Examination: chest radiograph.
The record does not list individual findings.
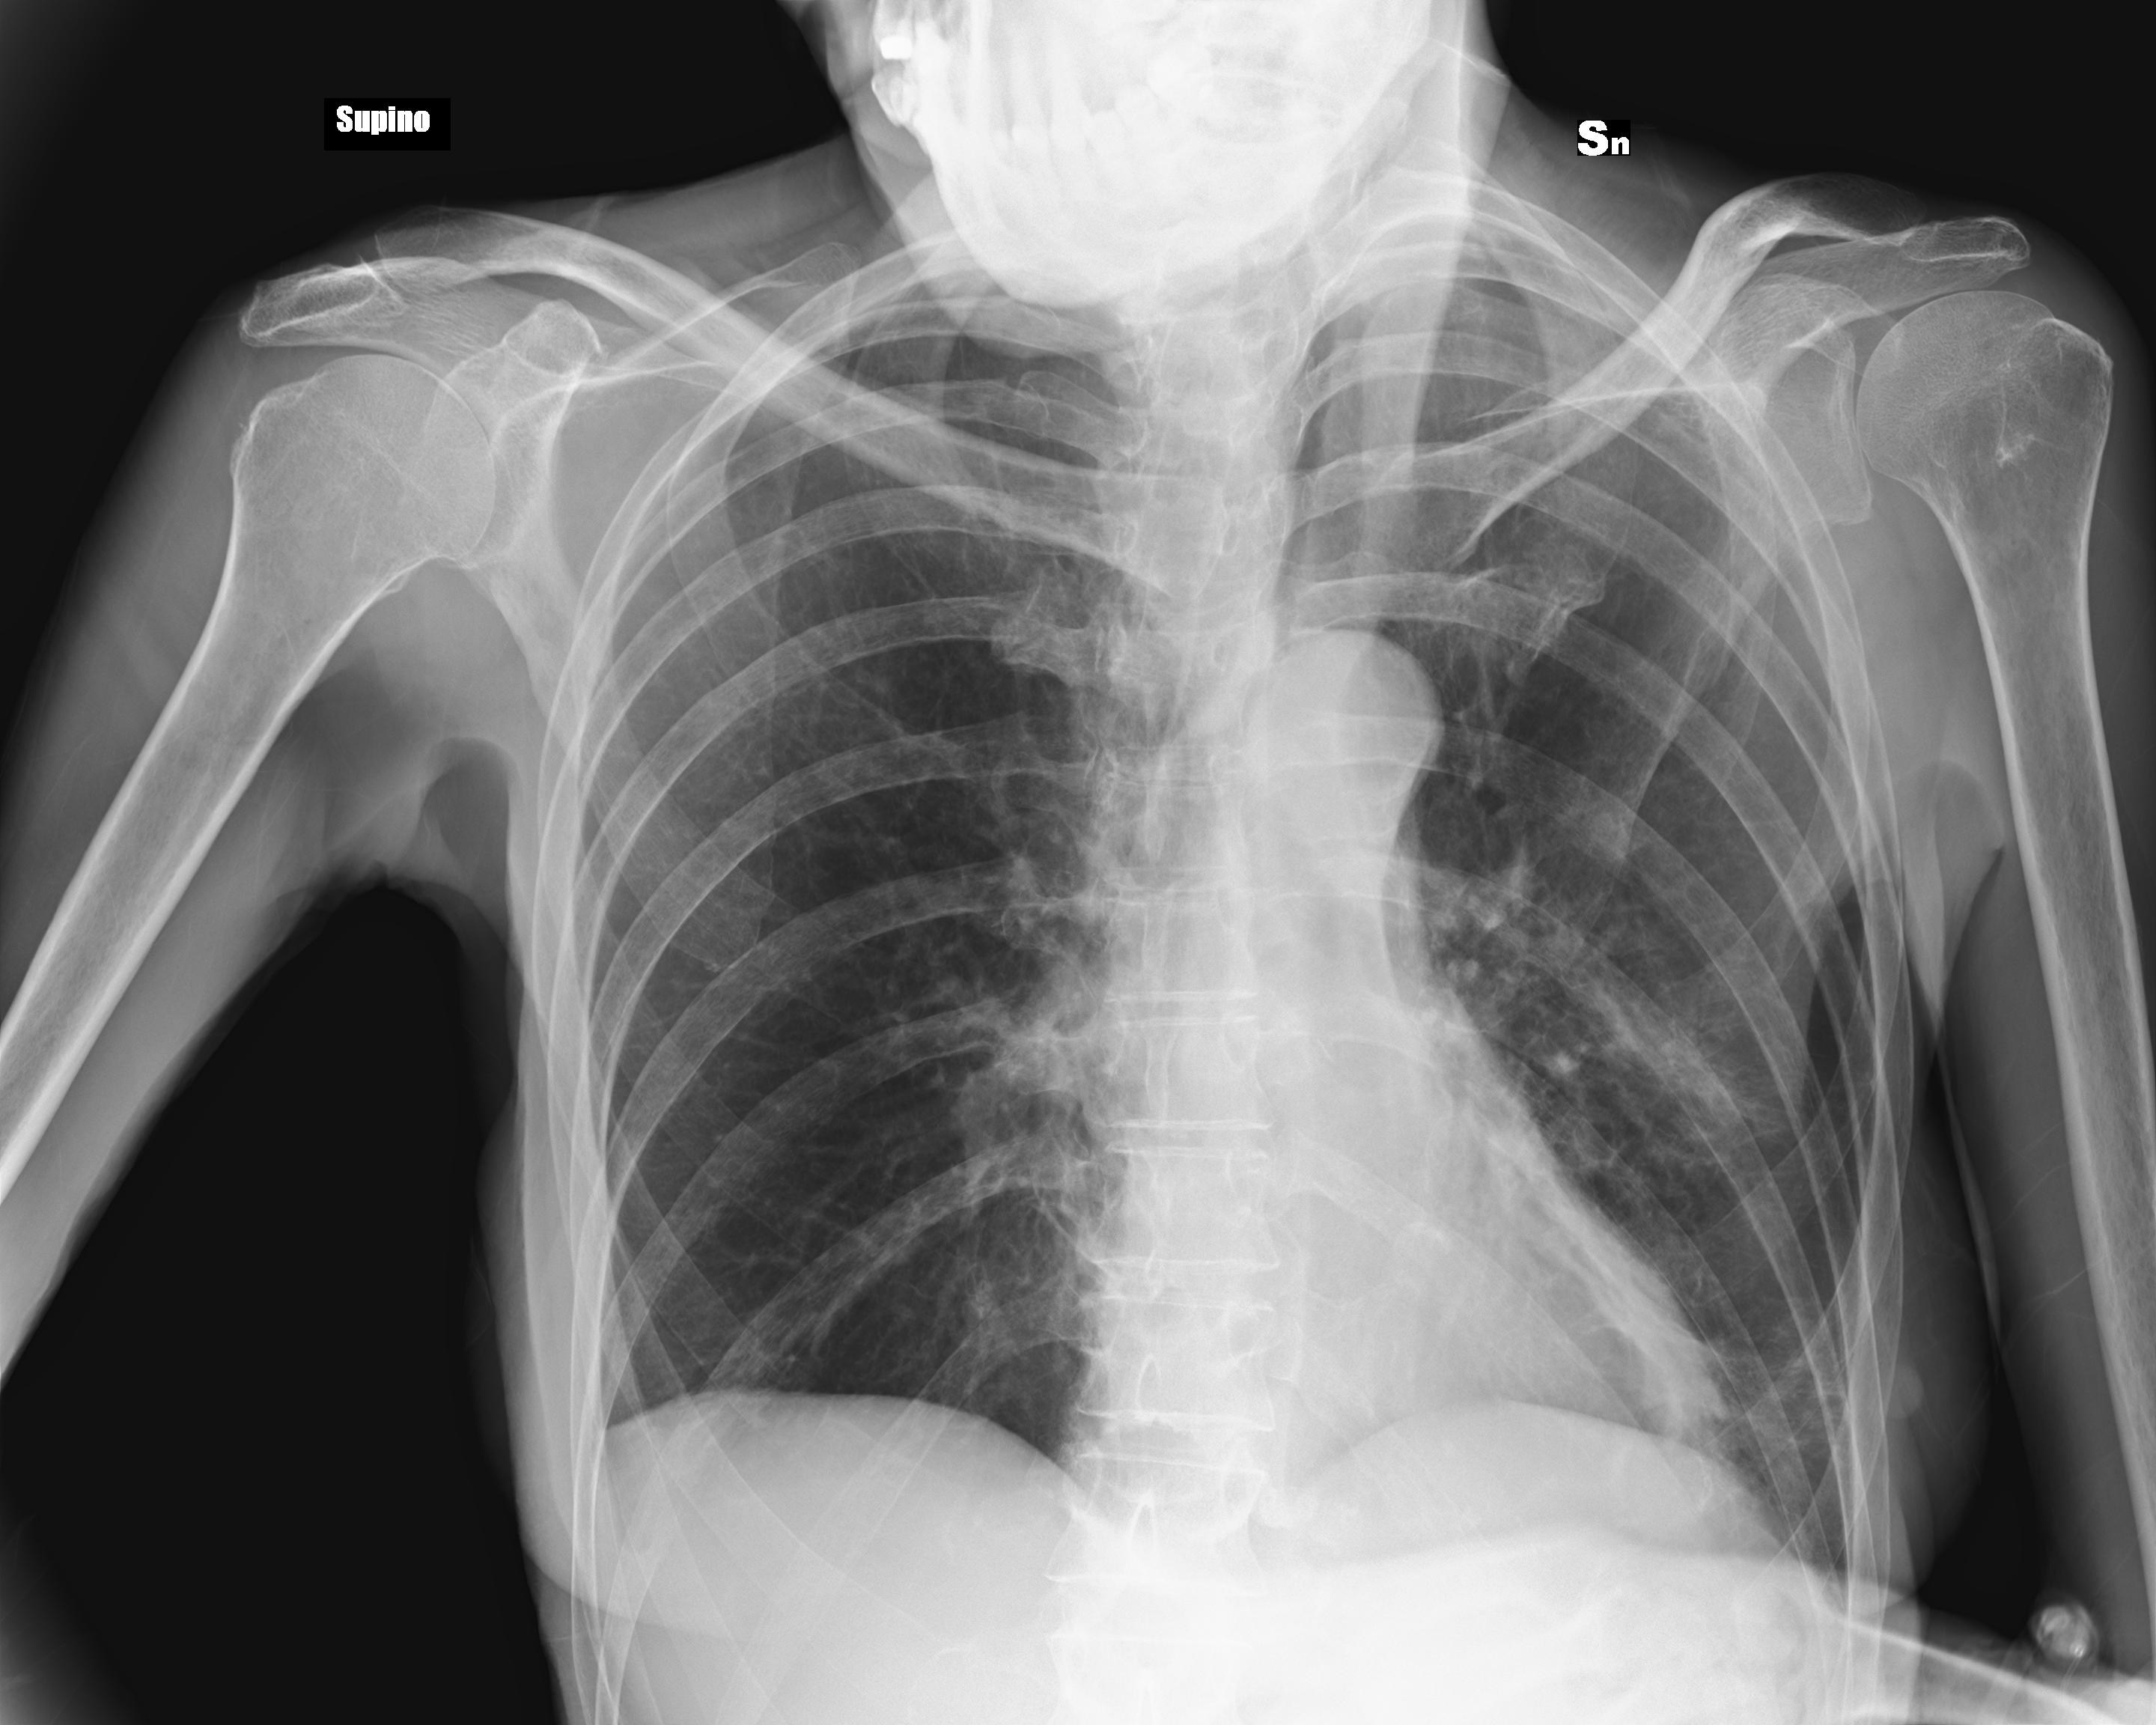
LABORATORY (SARS-CoV-2, nasopharyngeal swab):
Positive (virus detected).